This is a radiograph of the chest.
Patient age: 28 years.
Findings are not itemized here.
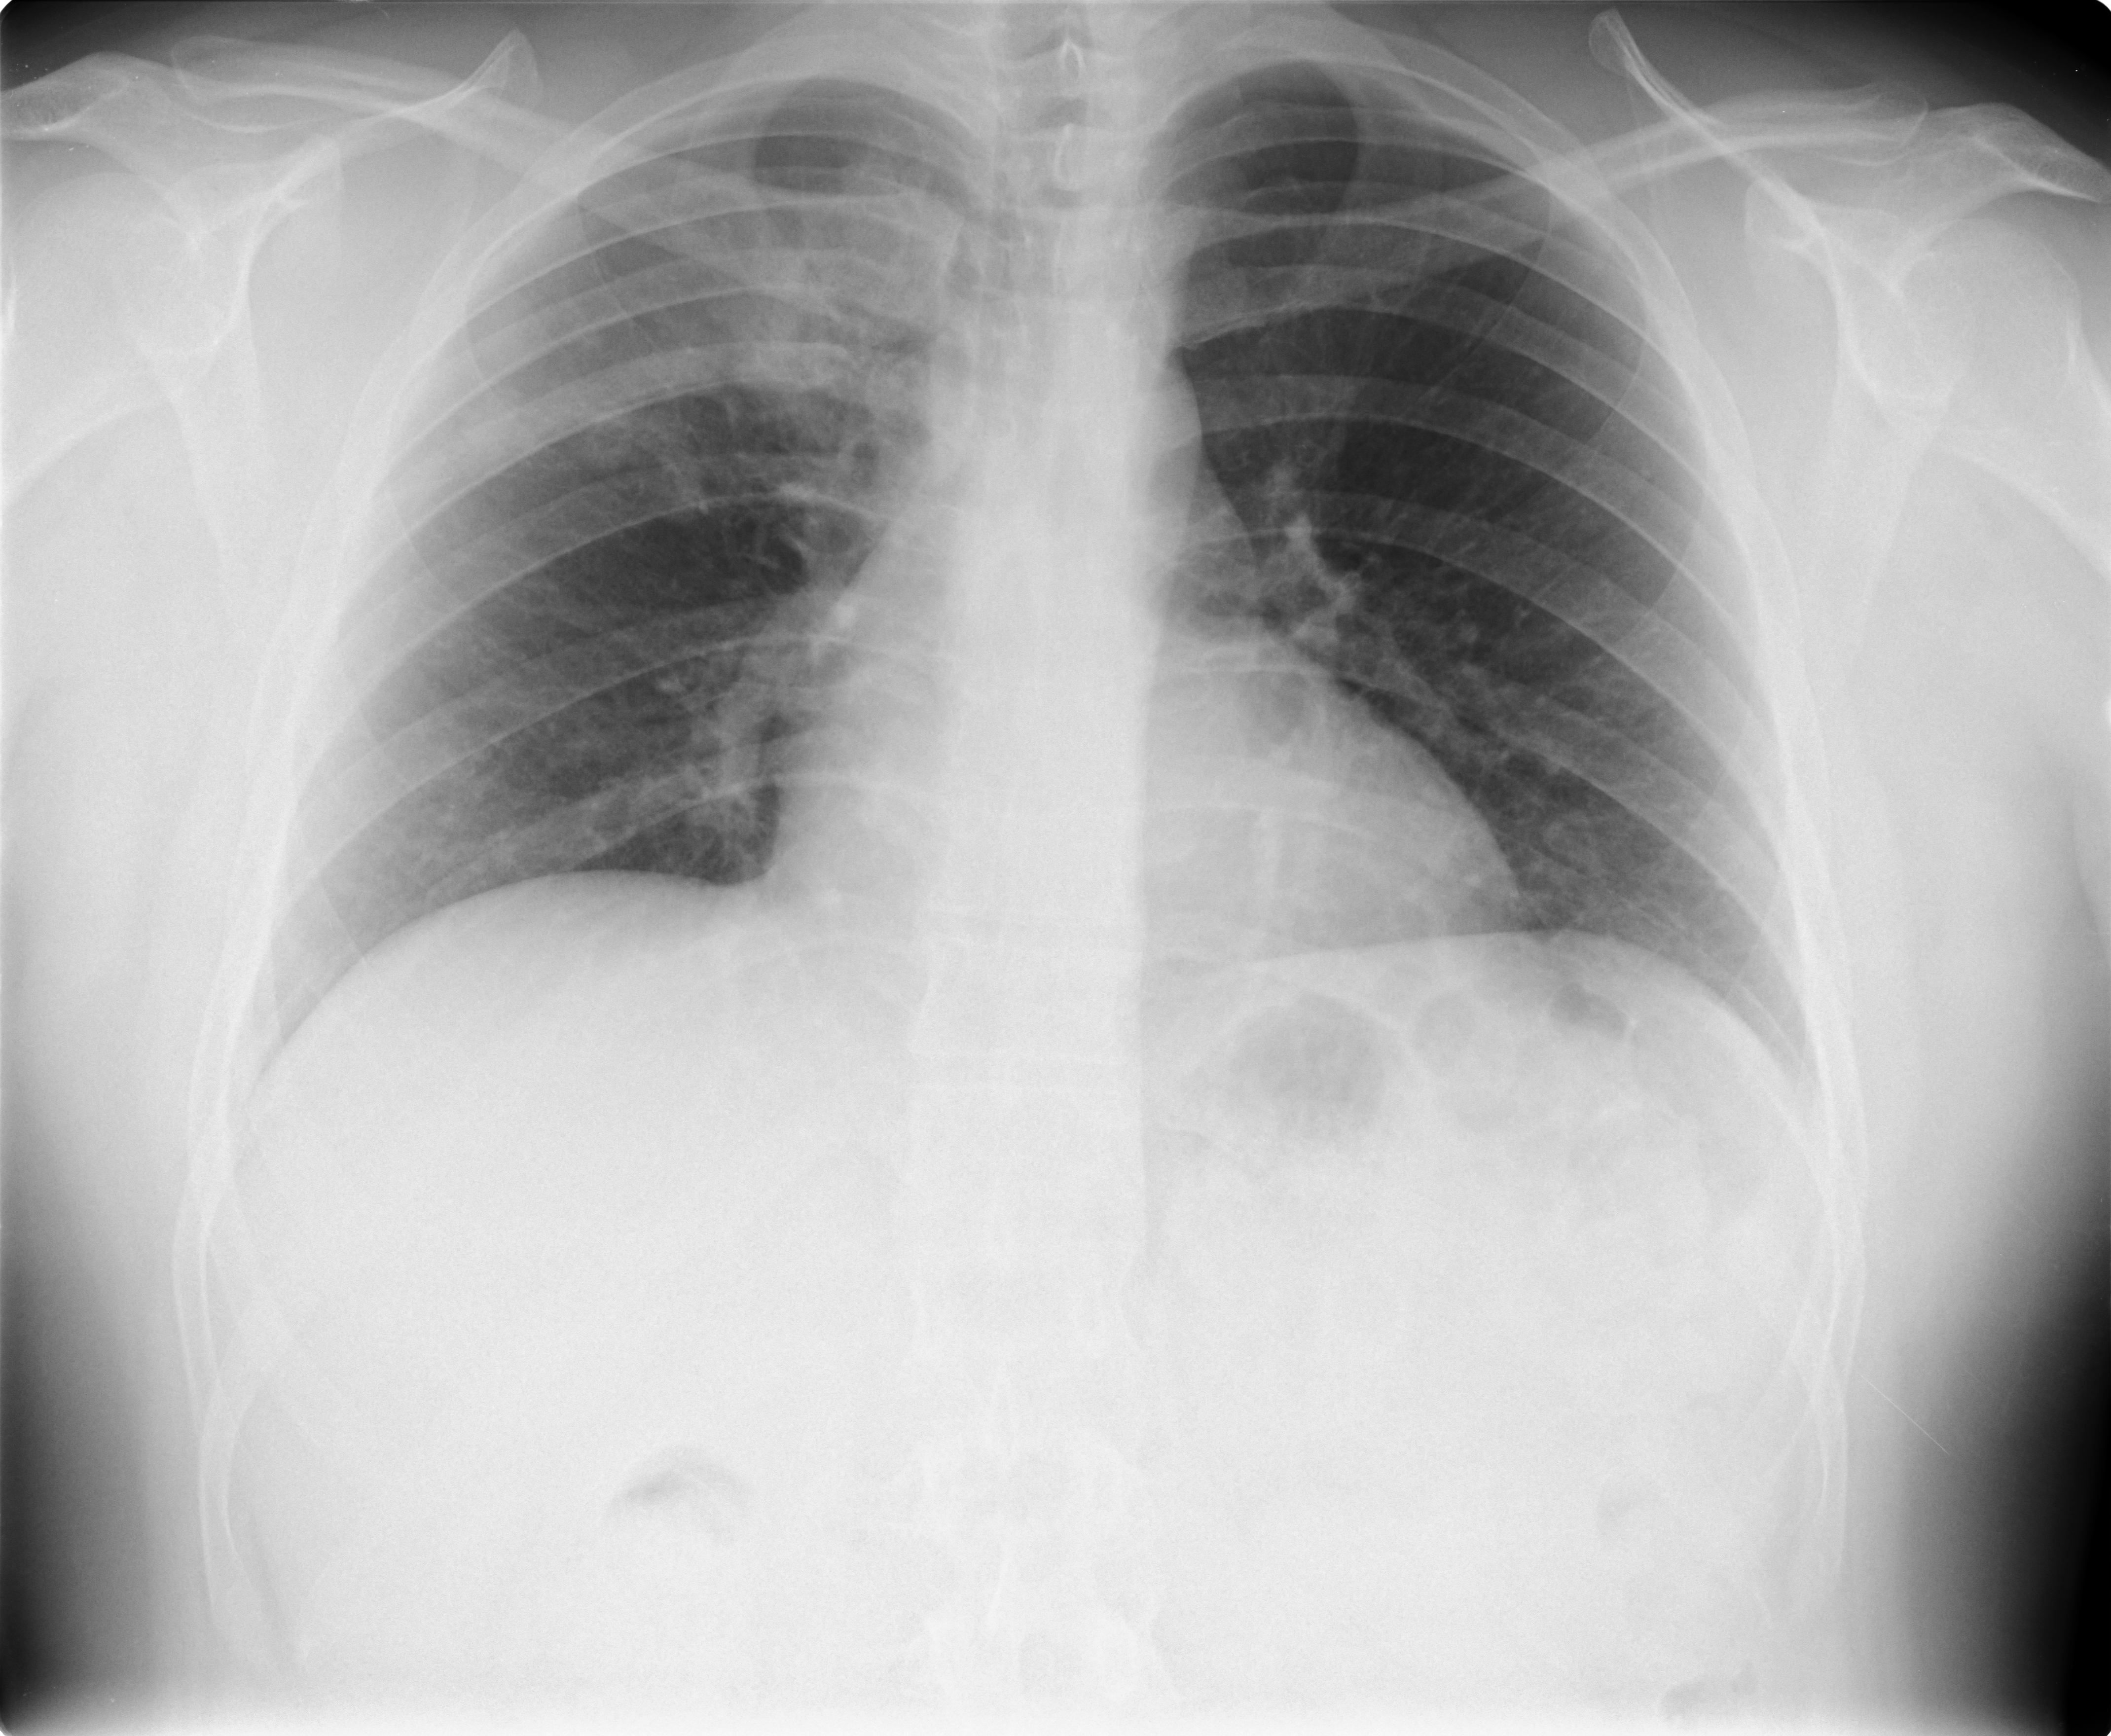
Patient sex: male
SARS-CoV-2 swab result: negative
Radiologists' label: abnormal (finding recorded)